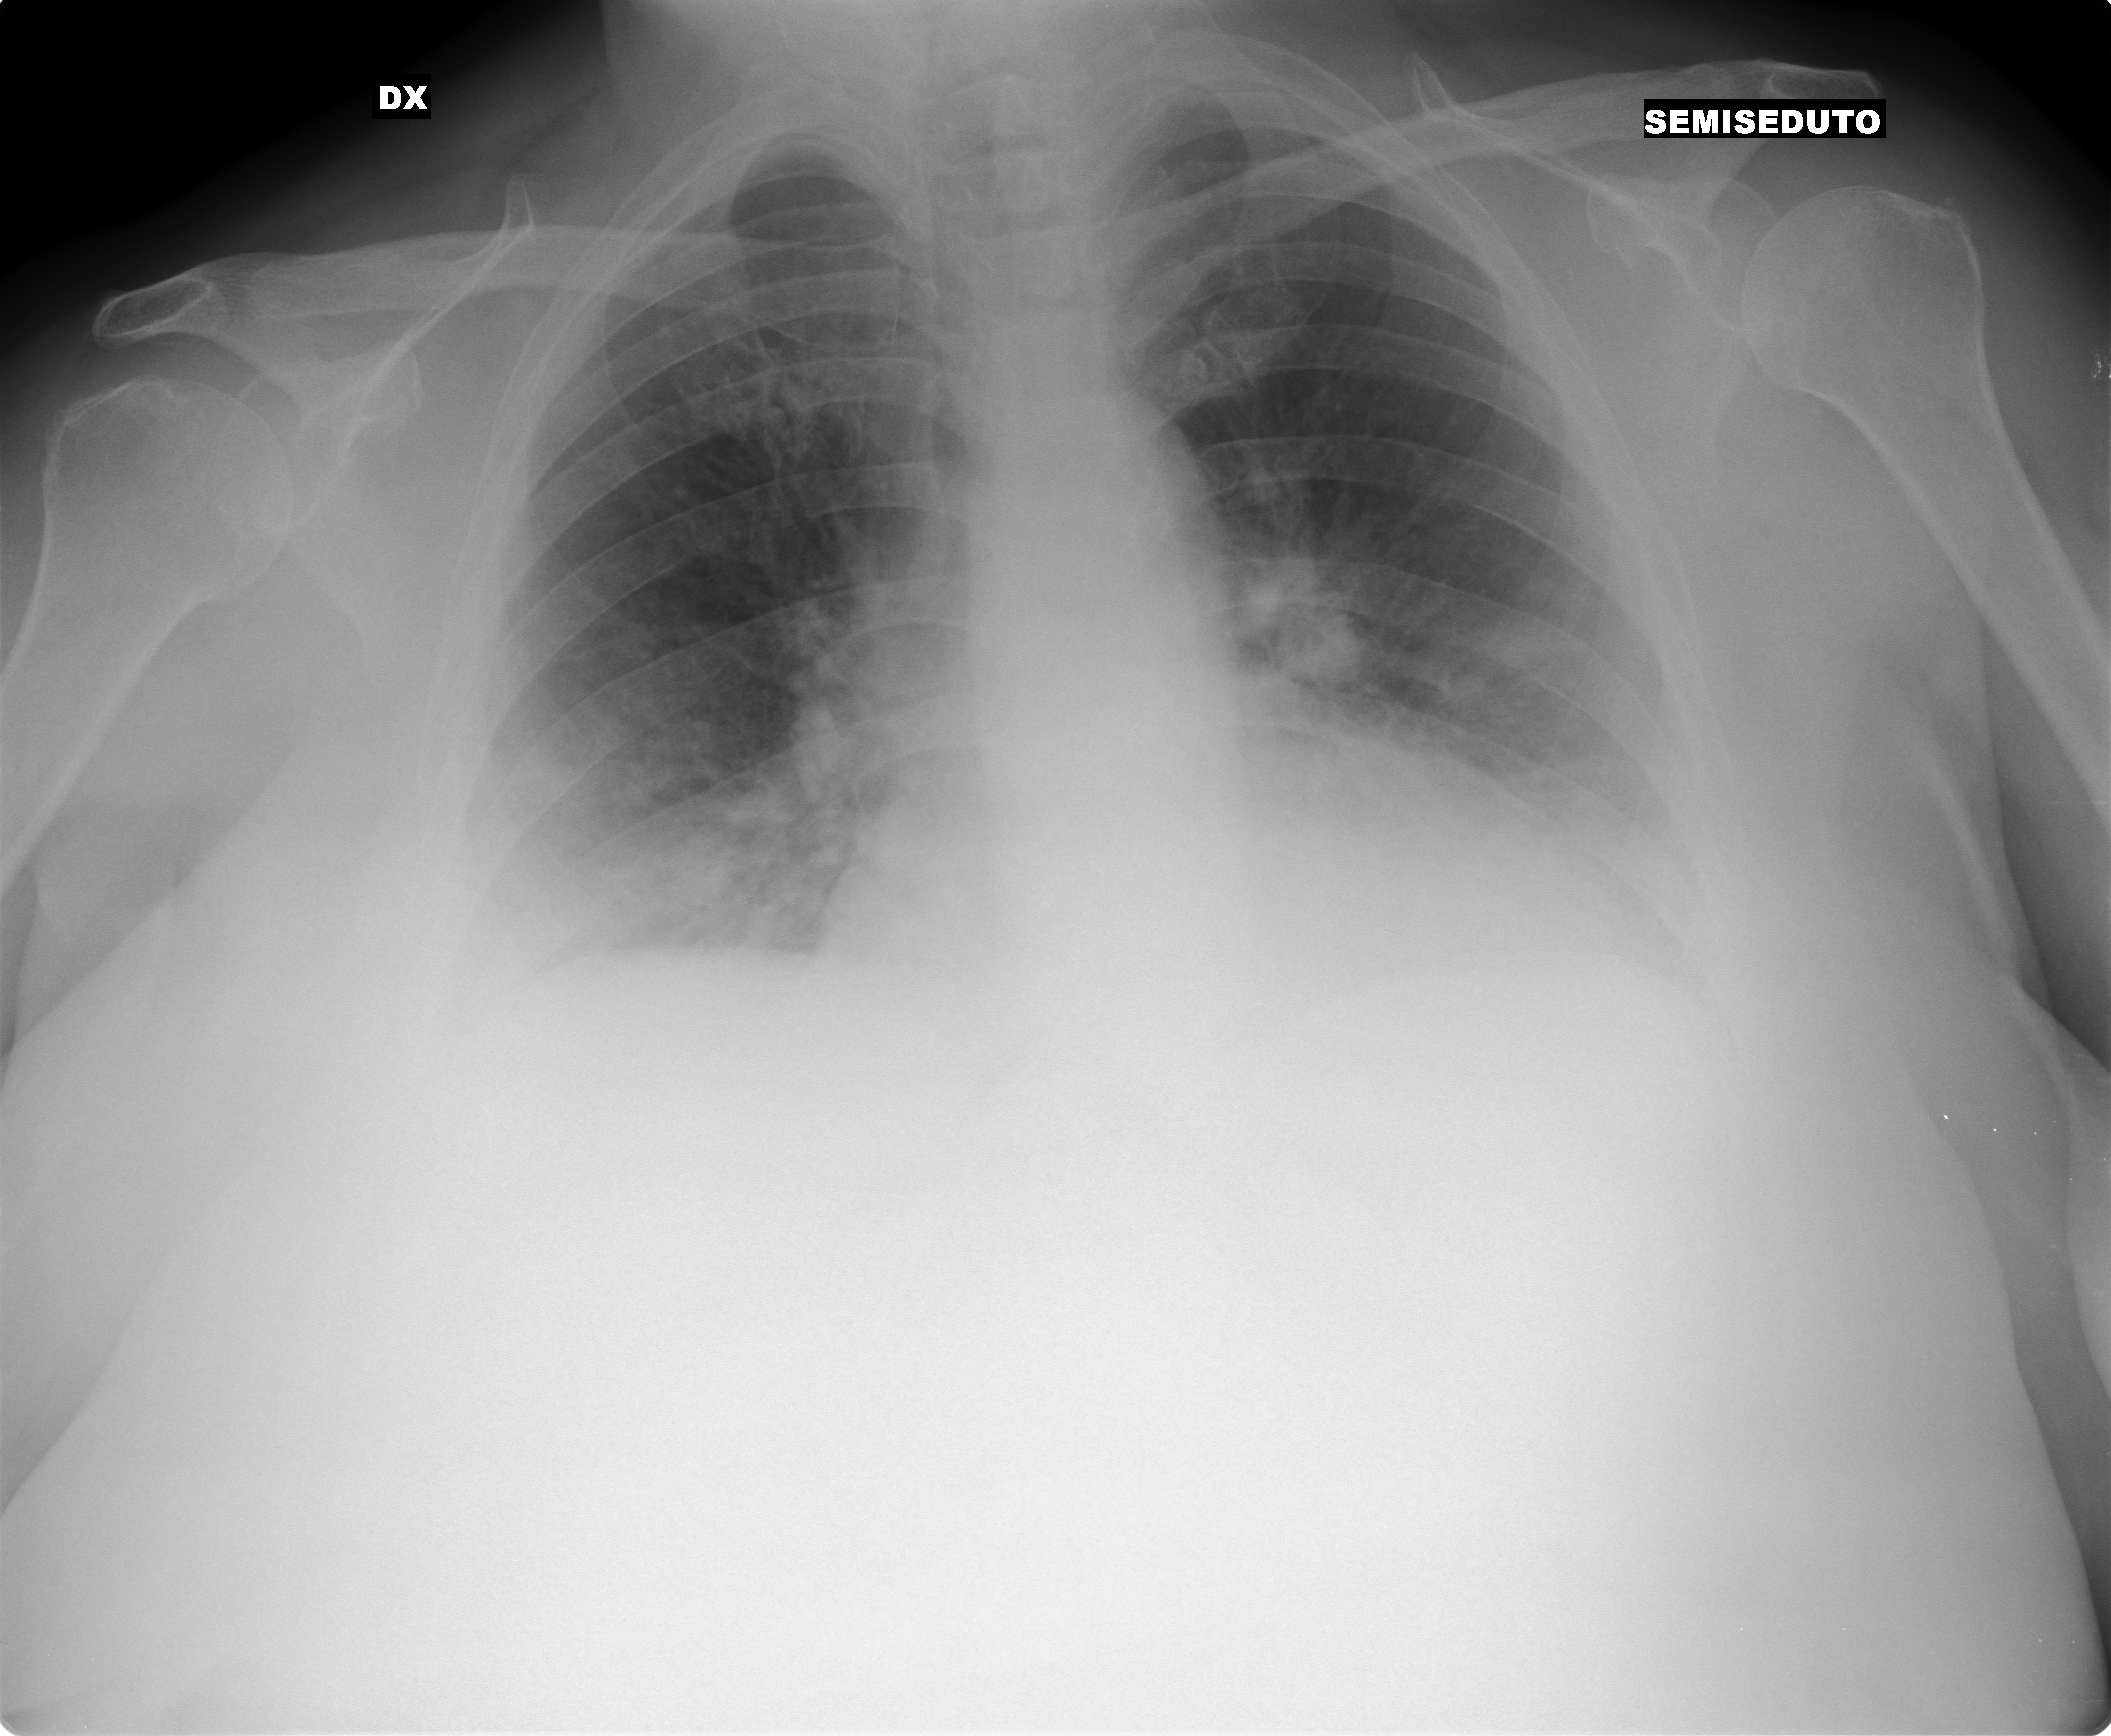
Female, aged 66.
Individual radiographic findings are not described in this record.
This is a radiograph of the chest.
LABORATORY (SARS-CoV-2, nasopharyngeal swab):
Positive (virus detected).
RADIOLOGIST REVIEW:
Abnormal (finding recorded).